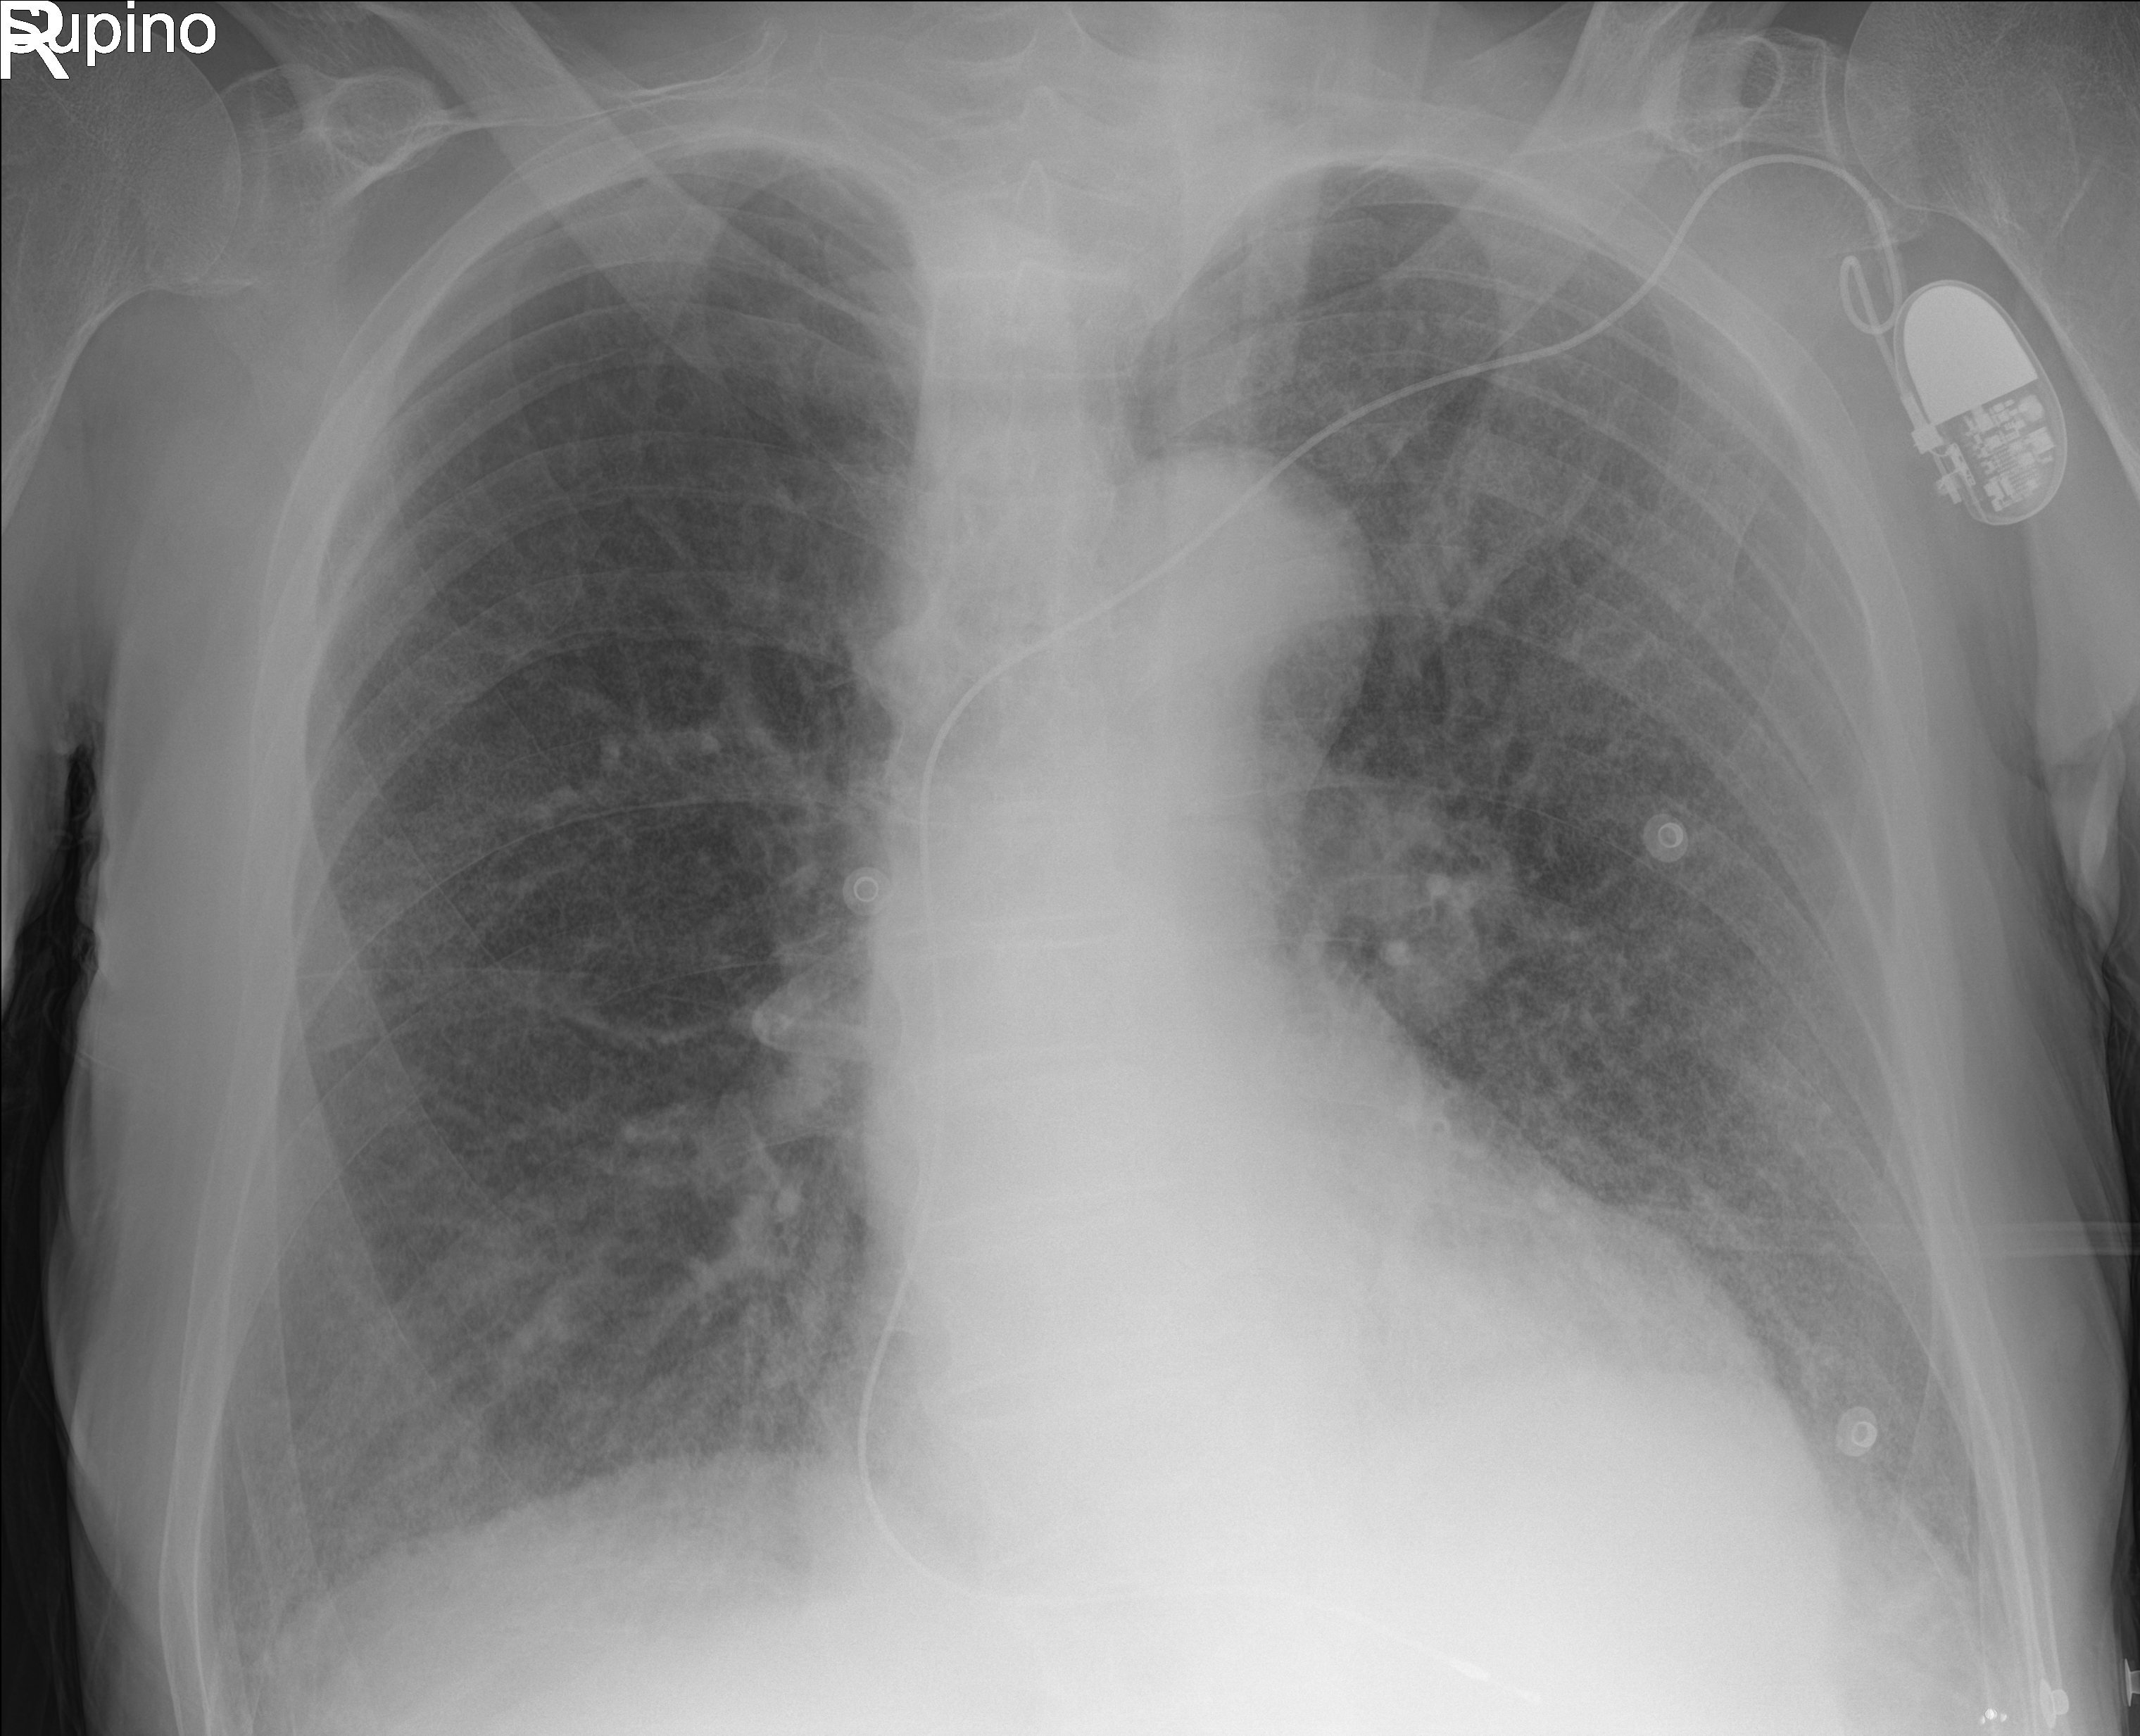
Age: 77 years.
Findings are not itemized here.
Examination: chest radiograph
Projection: AP (anteroposterior)
Sex: male
COVID-19 swab: positive